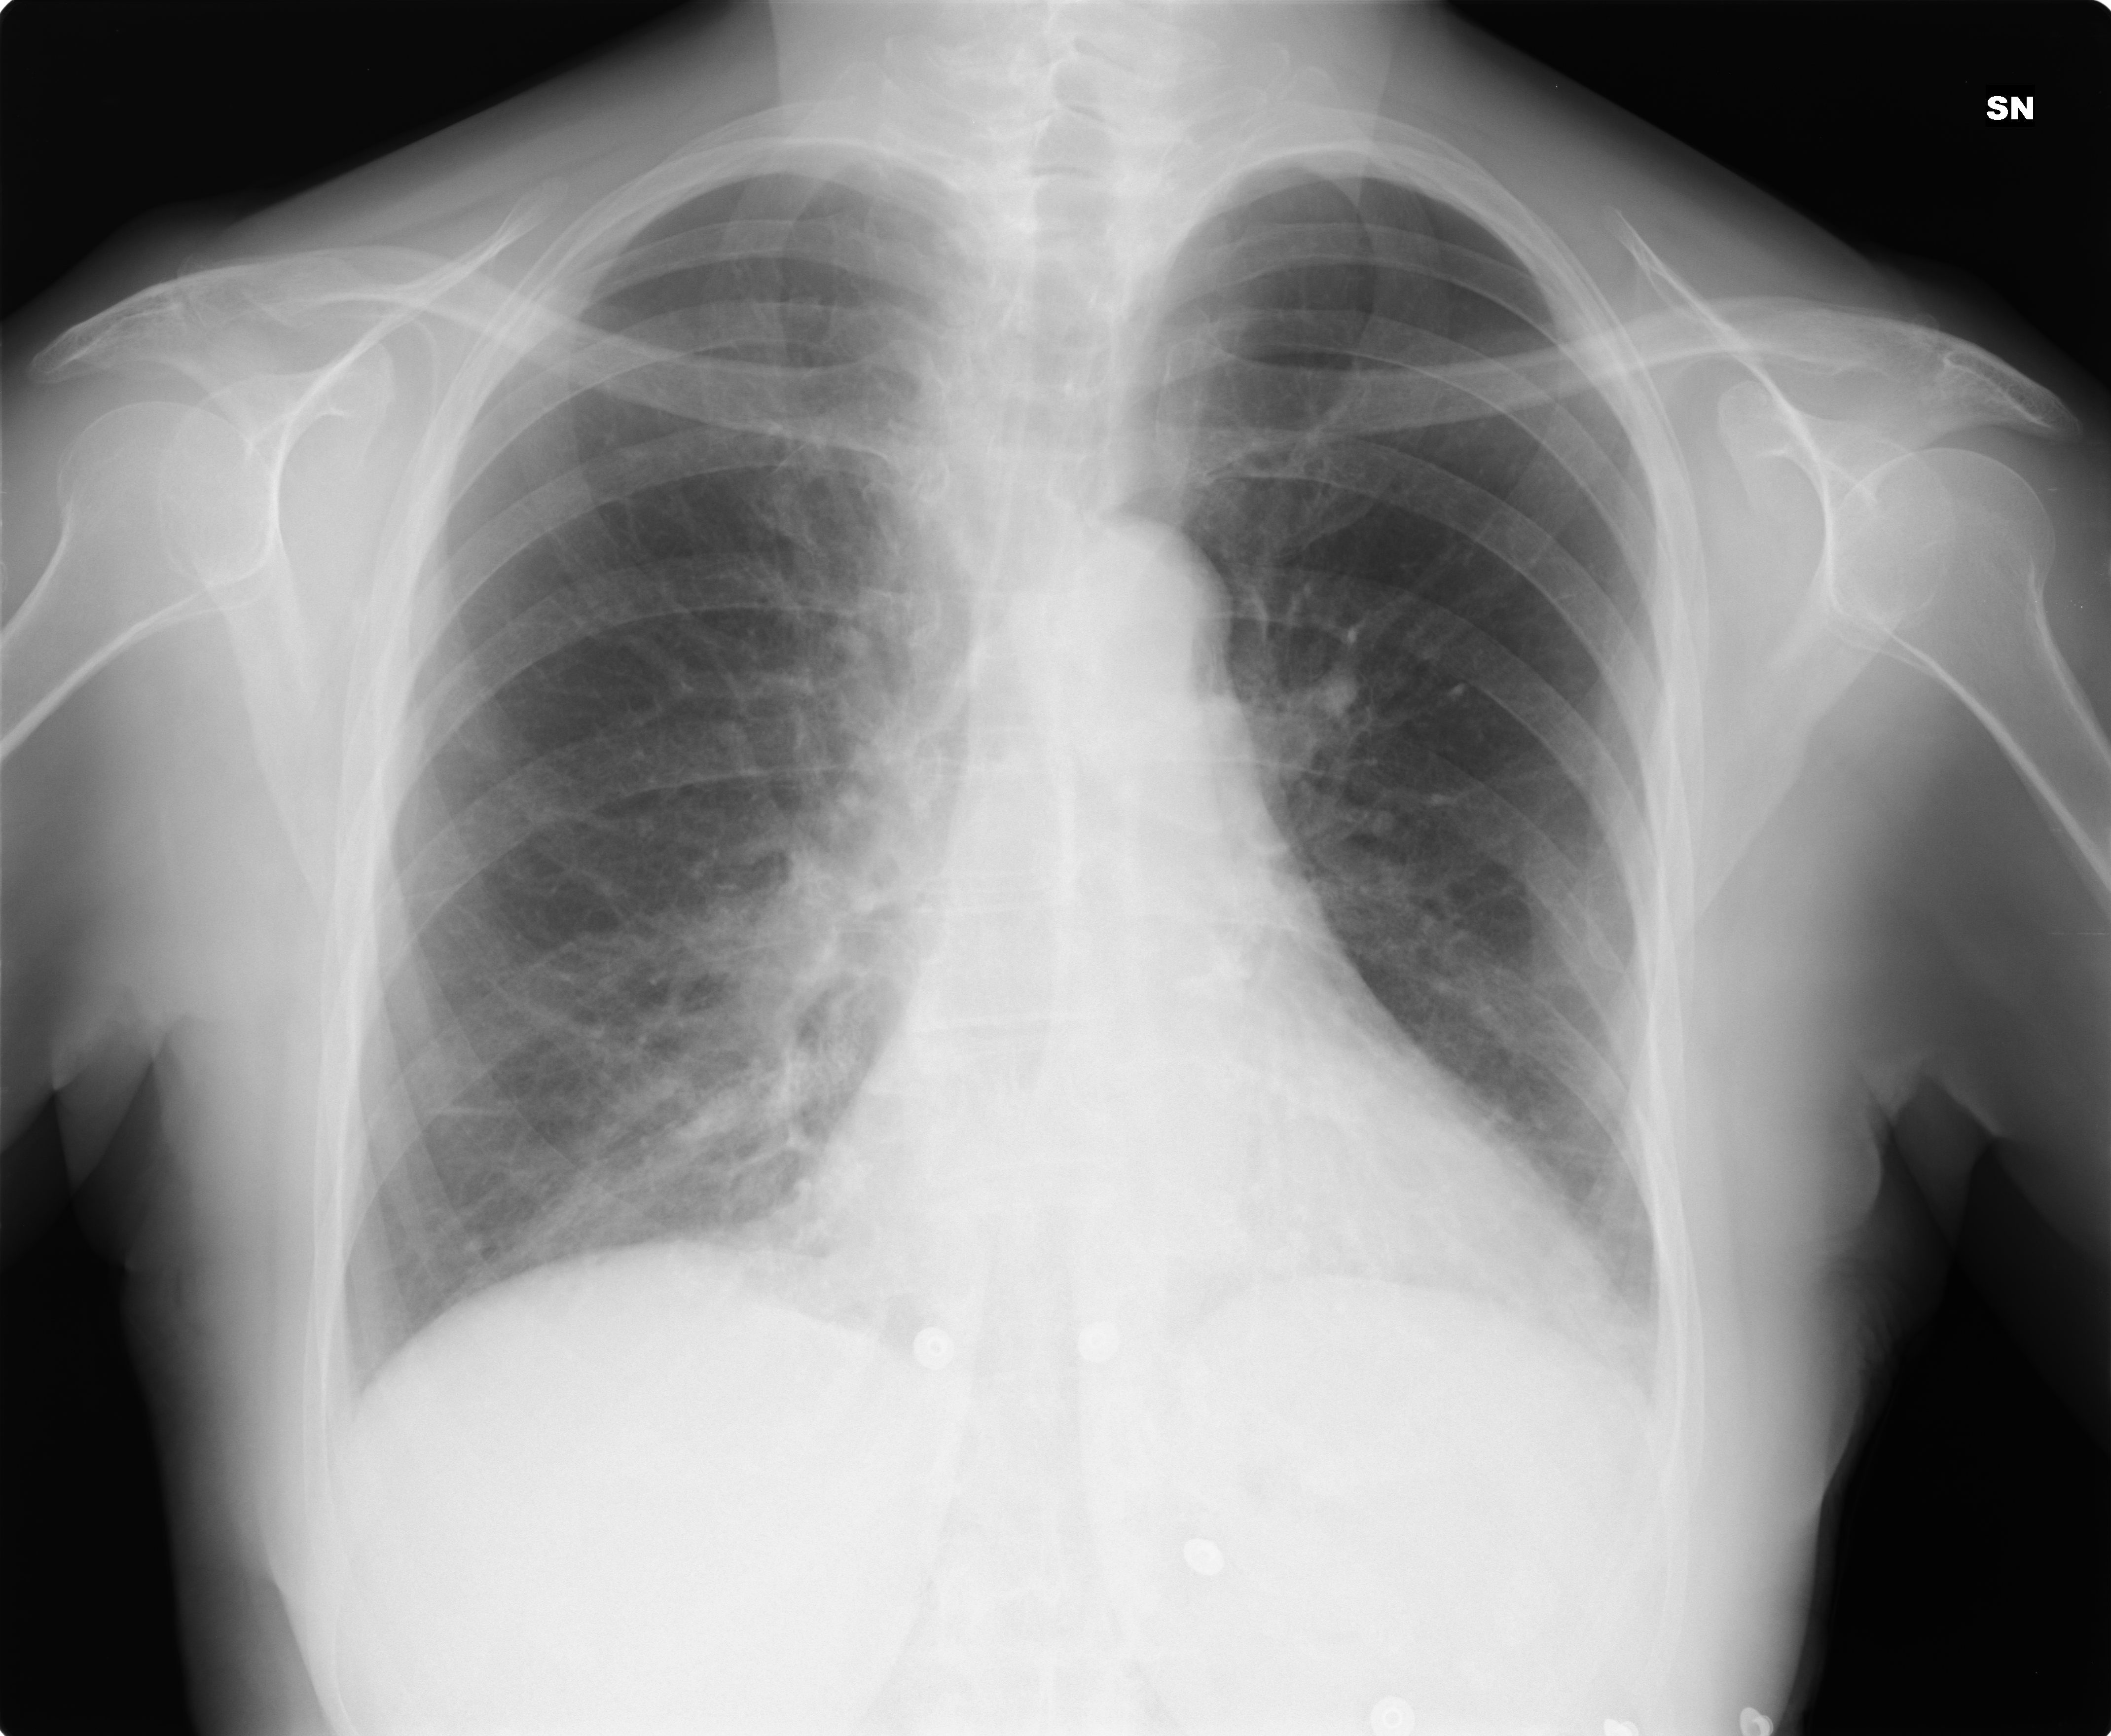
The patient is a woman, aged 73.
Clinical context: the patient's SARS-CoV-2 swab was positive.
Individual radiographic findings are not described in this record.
Radiograph of the thorax.
Radiologists recorded no apparent lung abnormality.